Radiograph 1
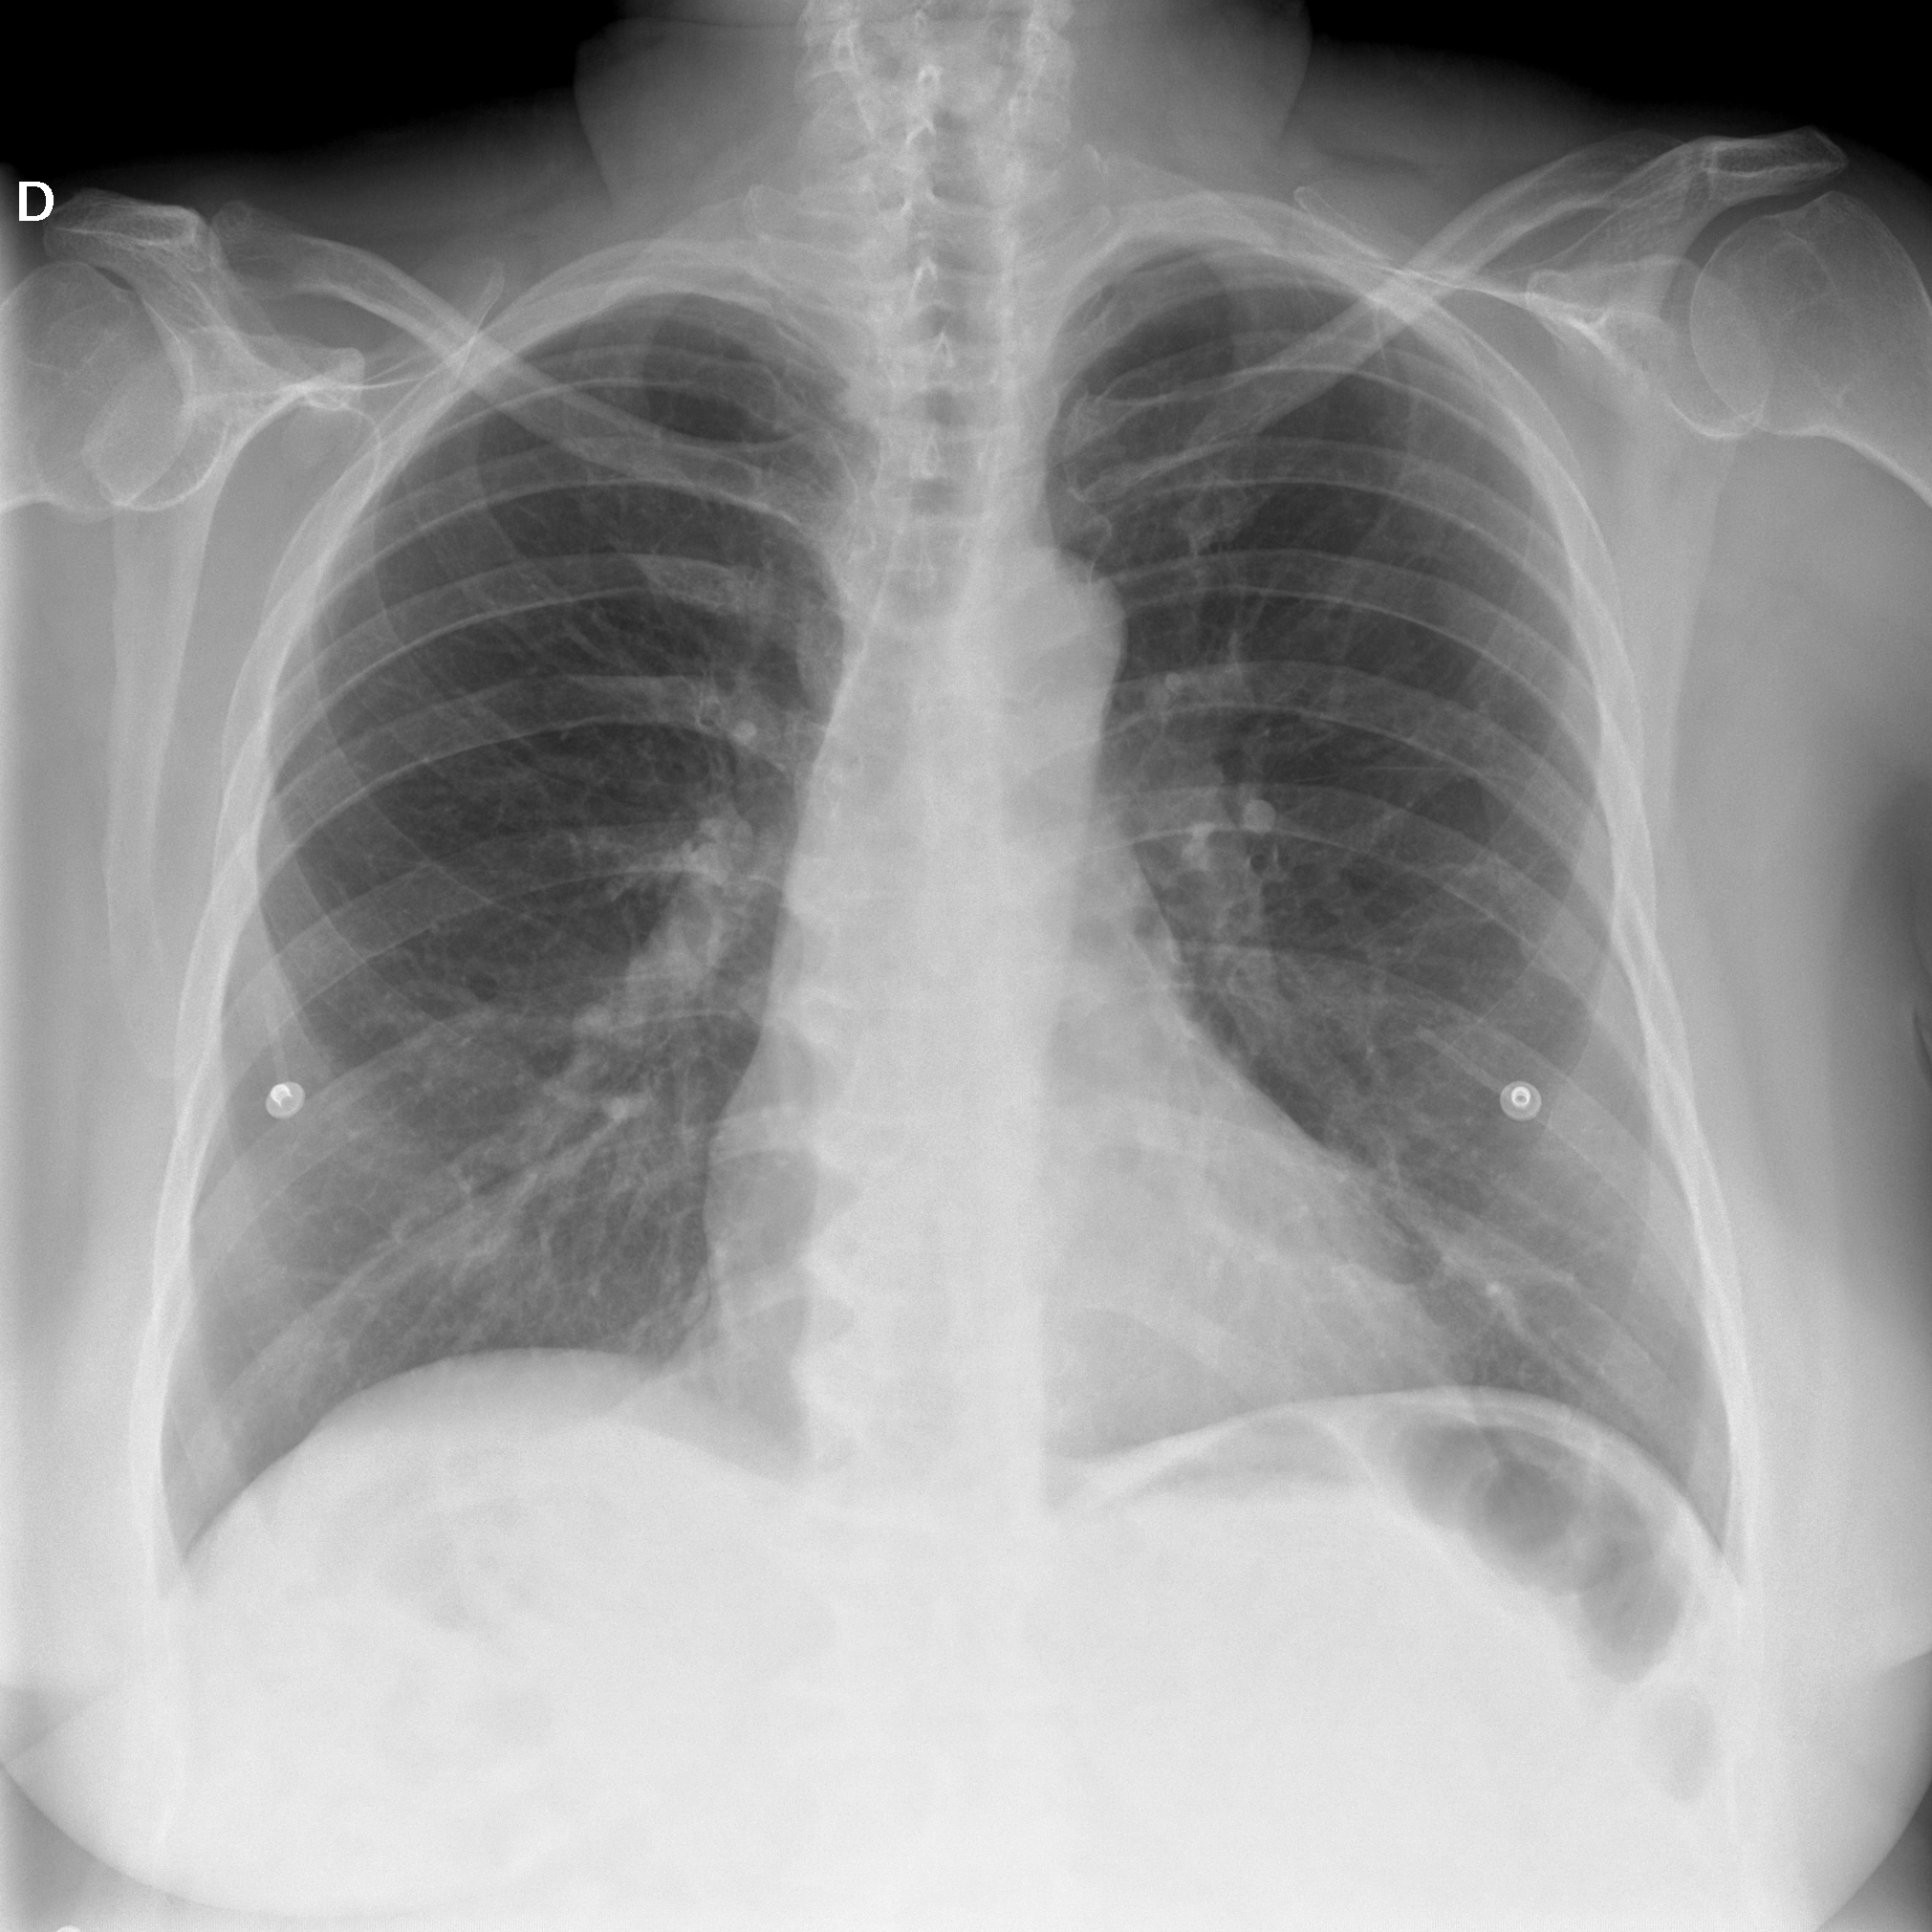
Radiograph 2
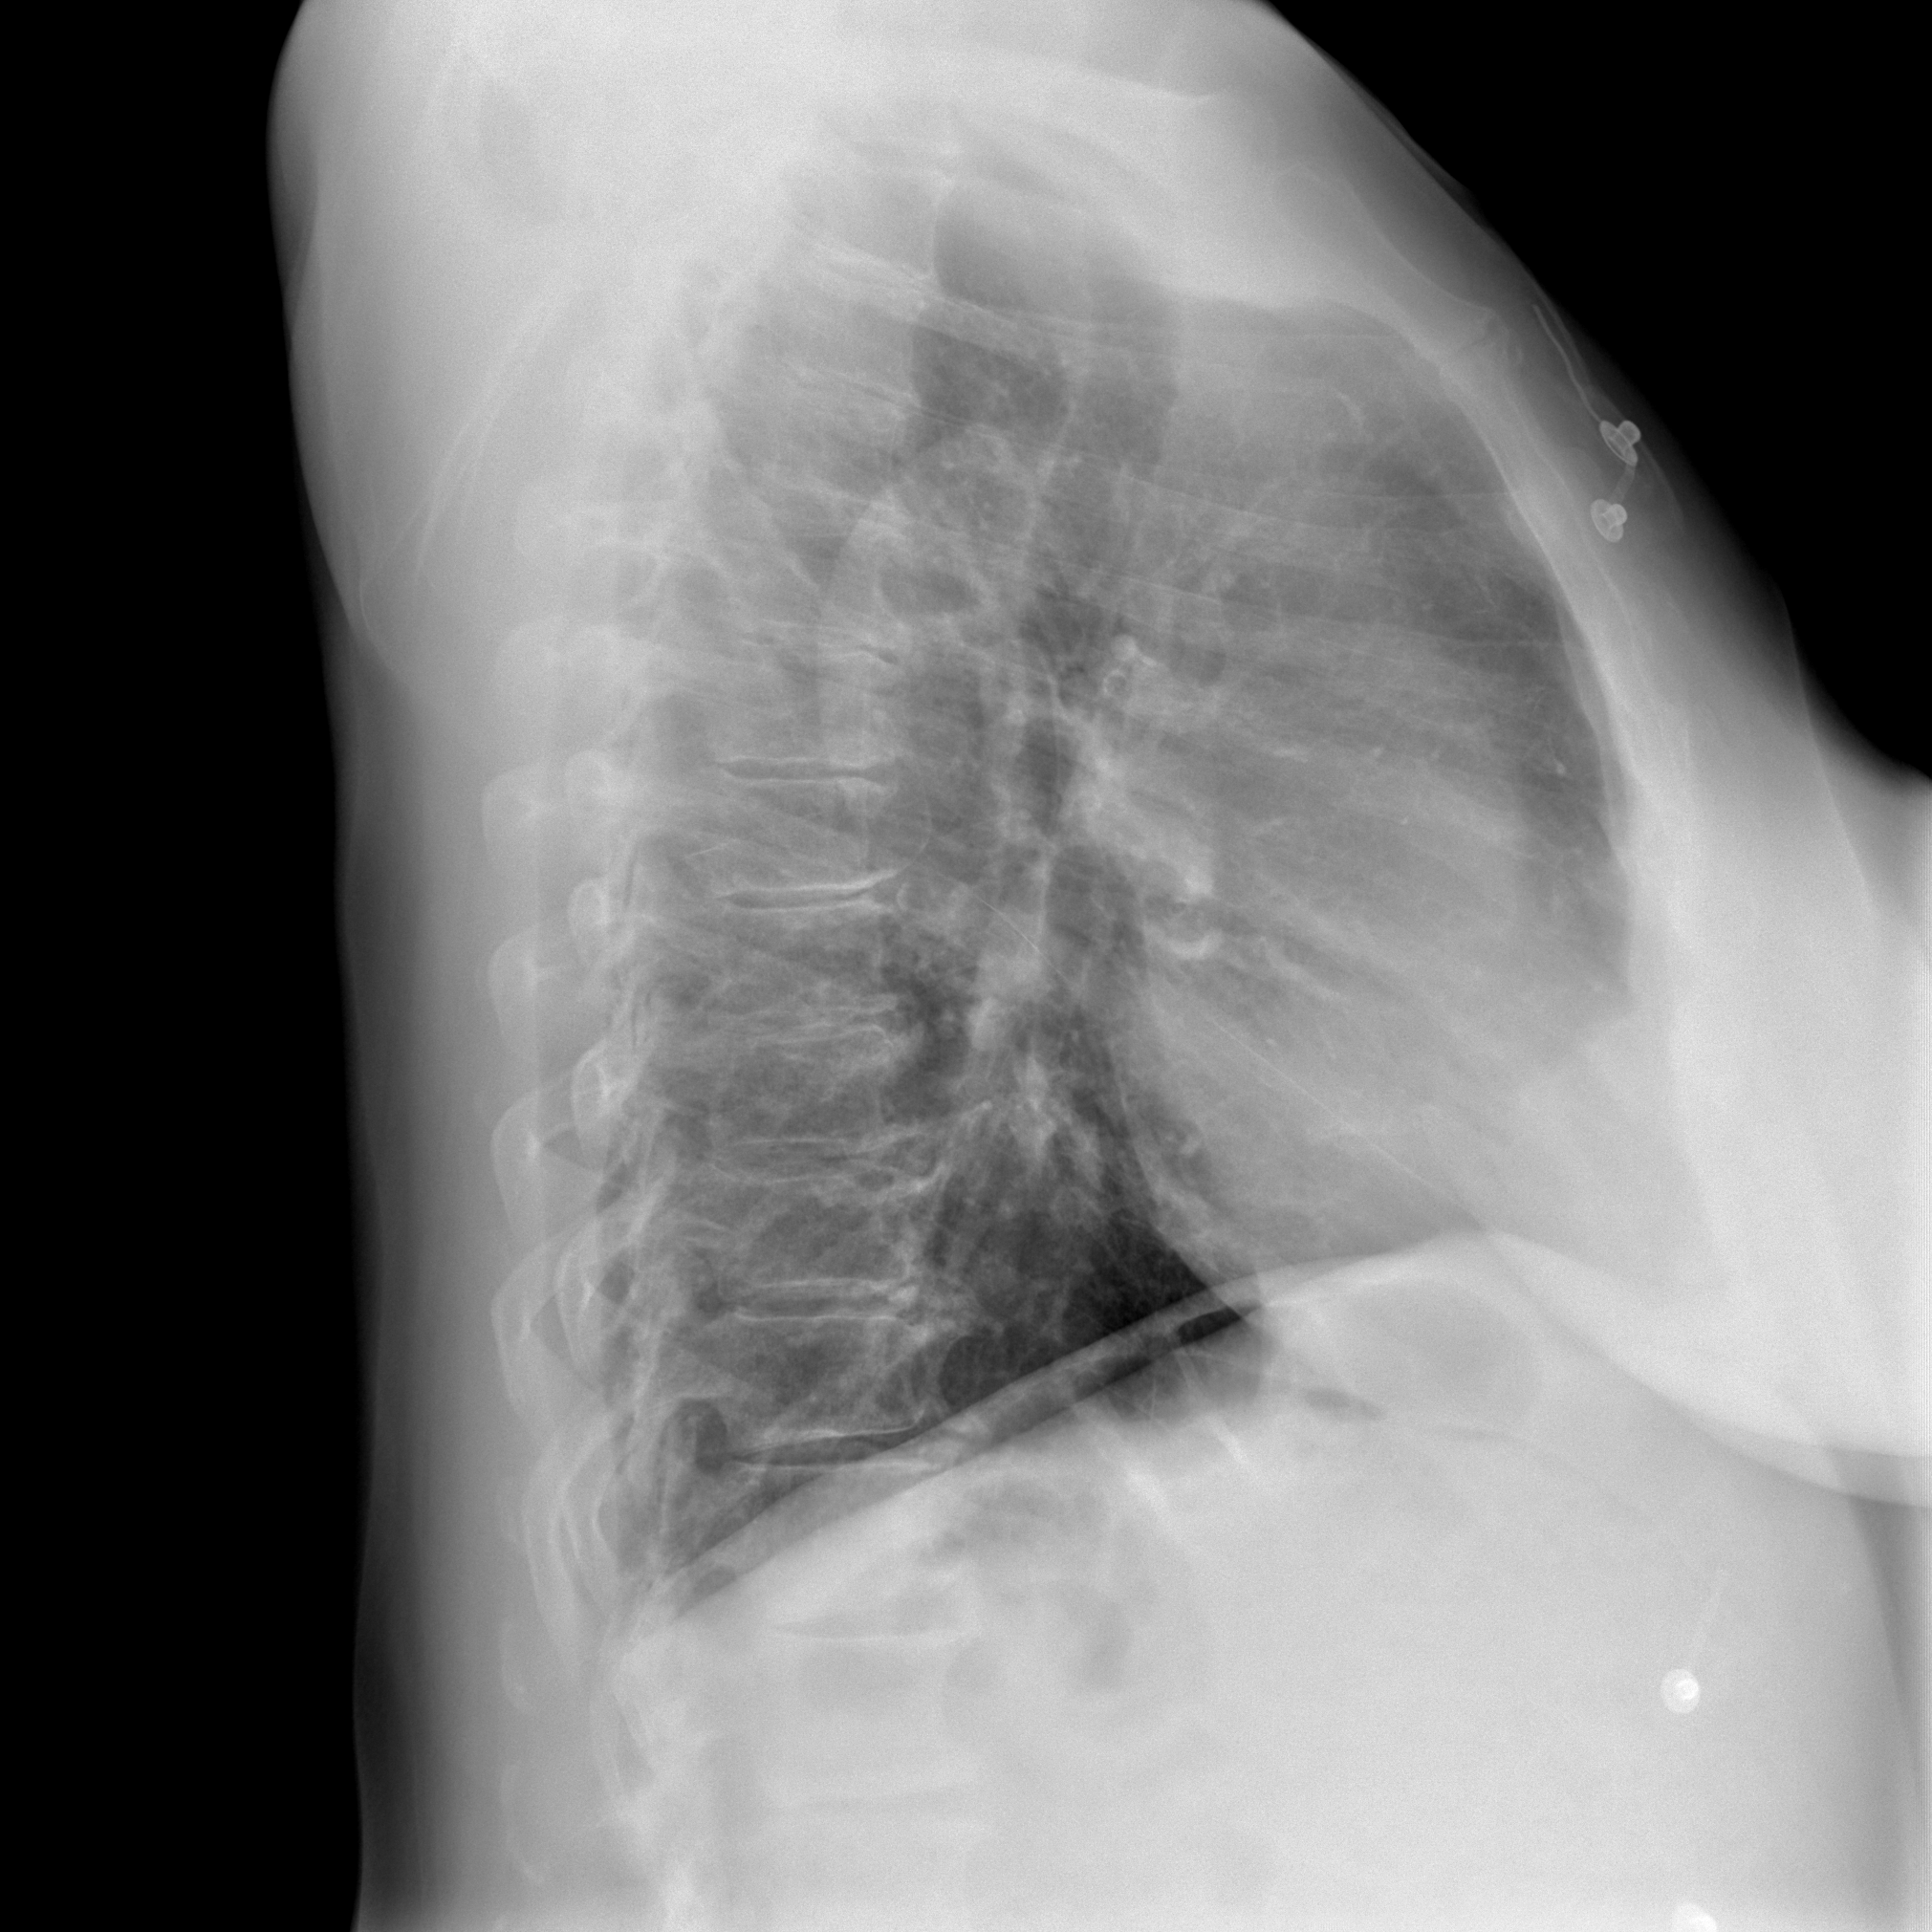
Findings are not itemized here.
Two chest films of the same patient: PA (Radiograph 1), lateral (Radiograph 2).
The nasopharyngeal swab was negative for SARS-CoV-2.
The examination was labelled as showing no apparent lung abnormality.